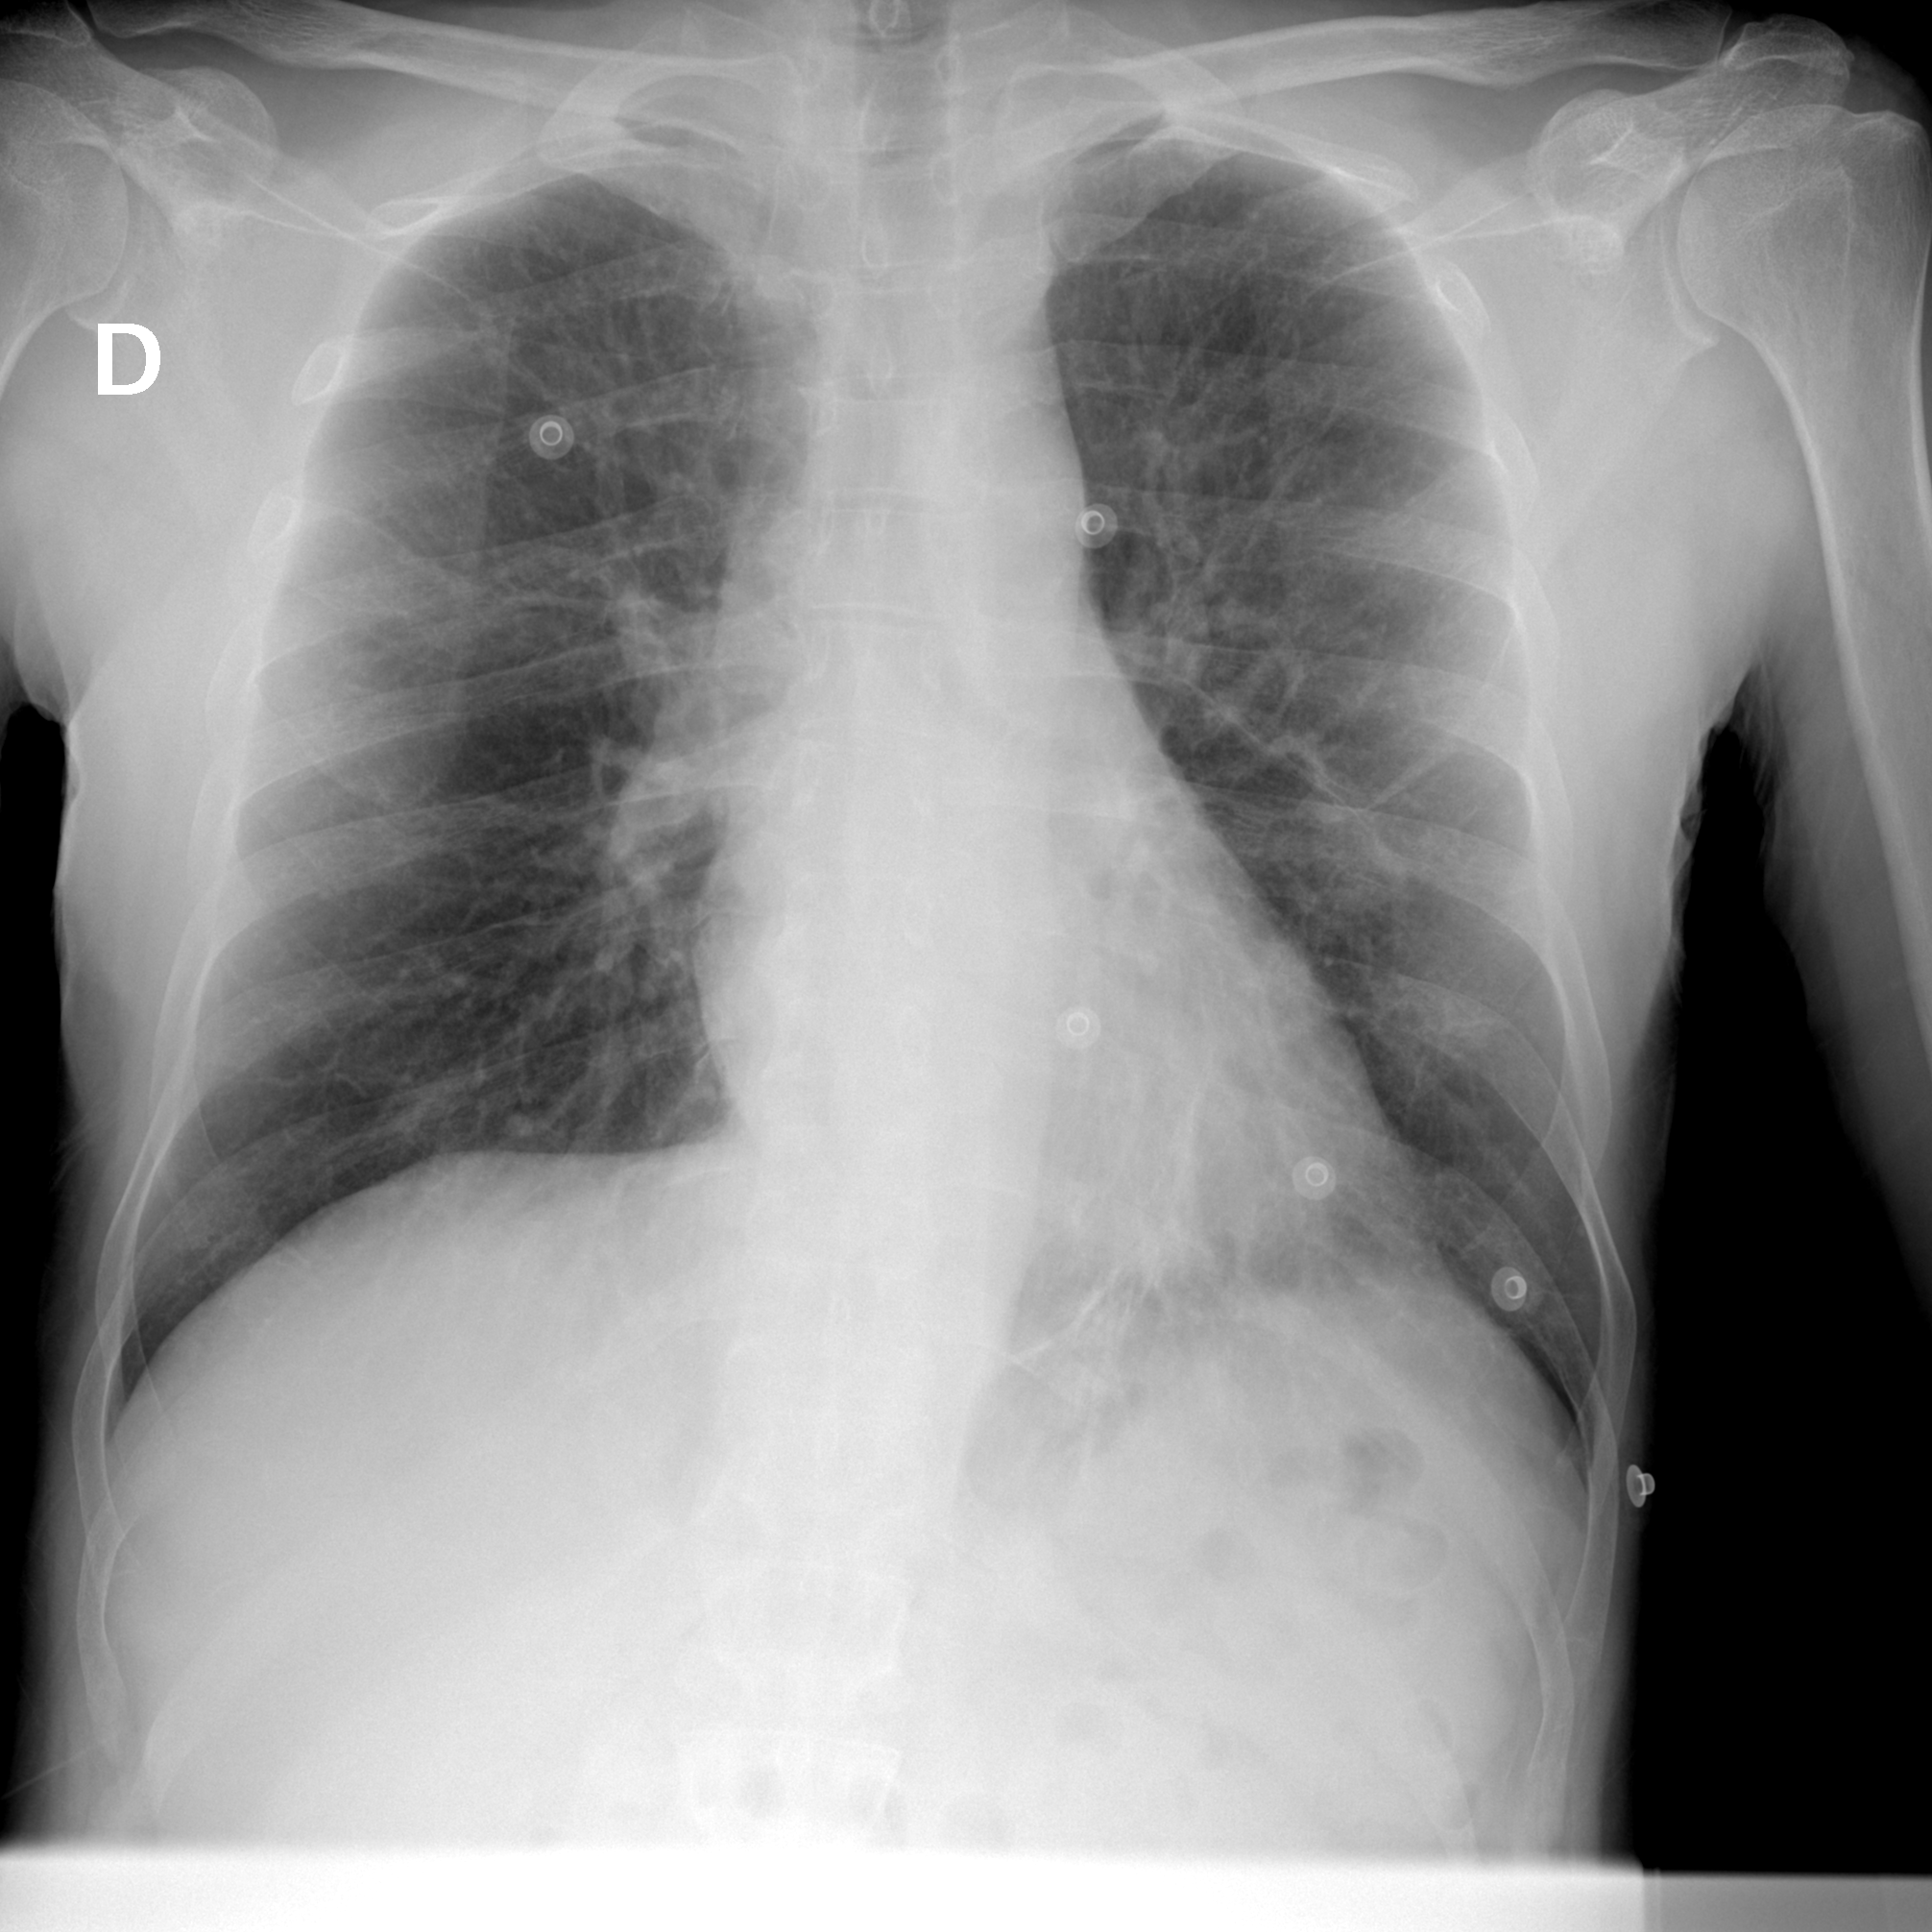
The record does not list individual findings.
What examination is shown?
Chest radiograph, AP view.
The nasopharyngeal swab was positive for SARS-CoV-2.